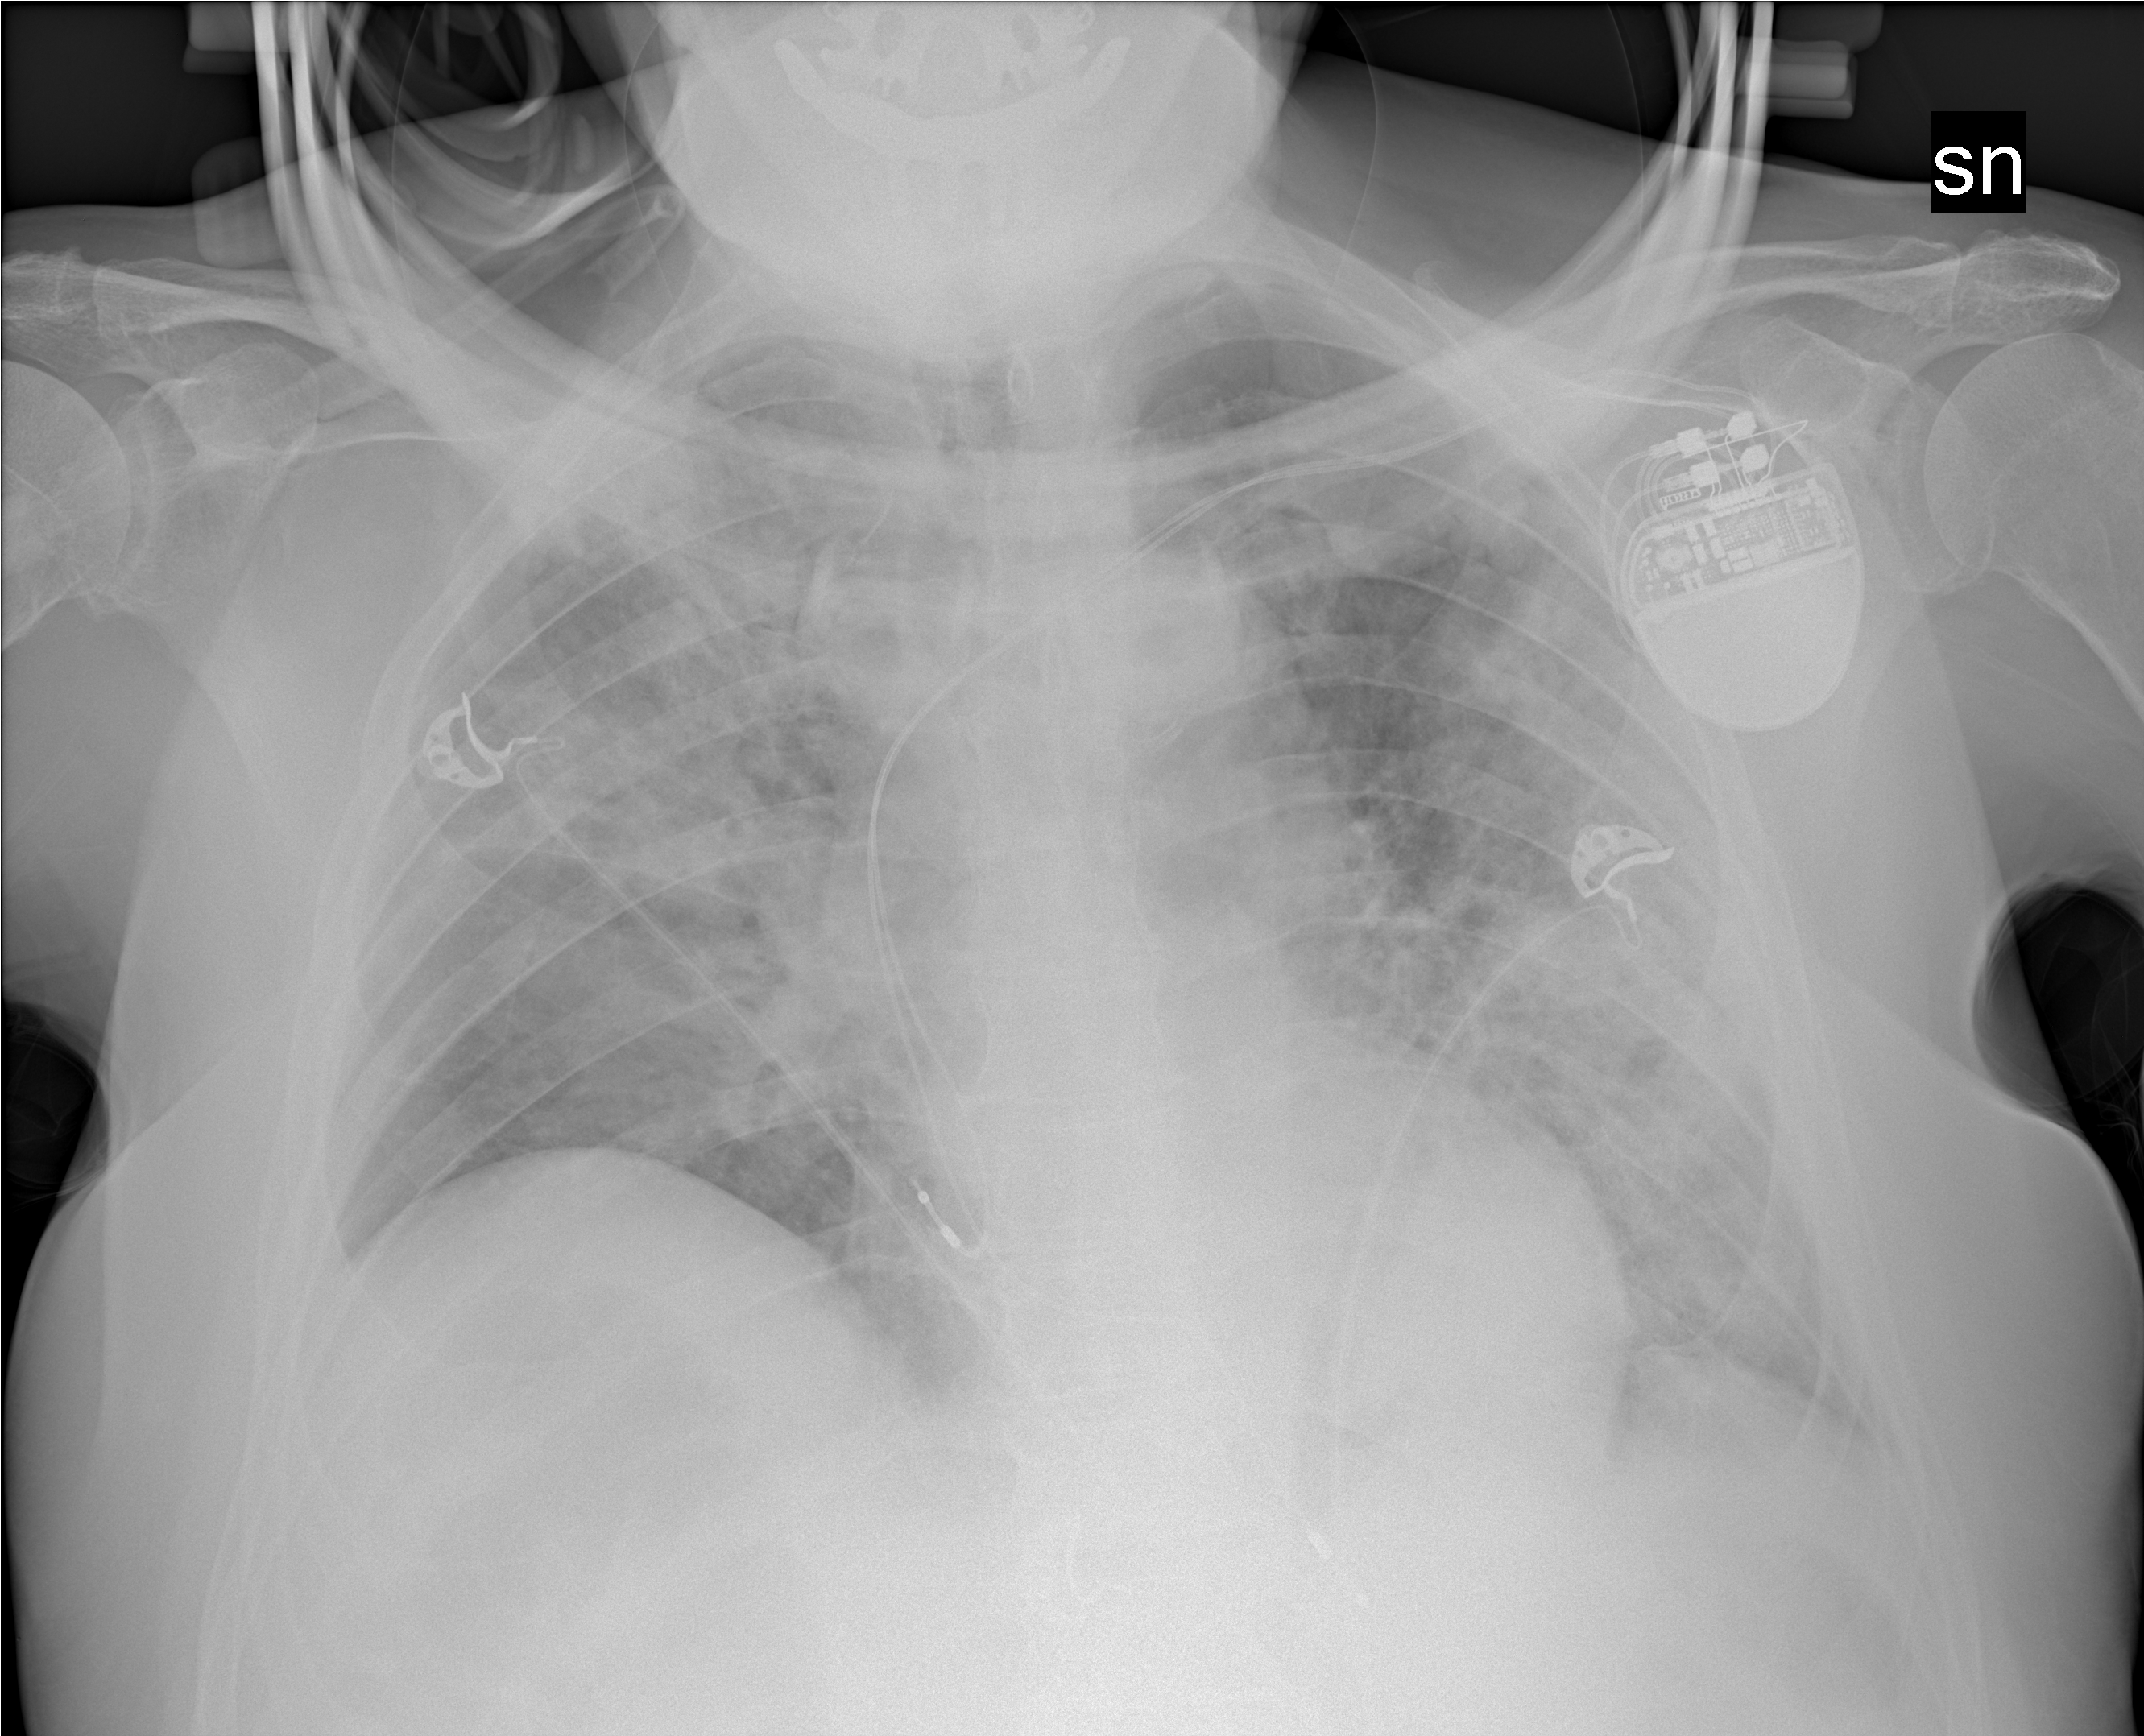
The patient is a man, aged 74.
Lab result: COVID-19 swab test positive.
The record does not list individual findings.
CXR, AP.
A radiological abnormality was recorded on review by radiologists.